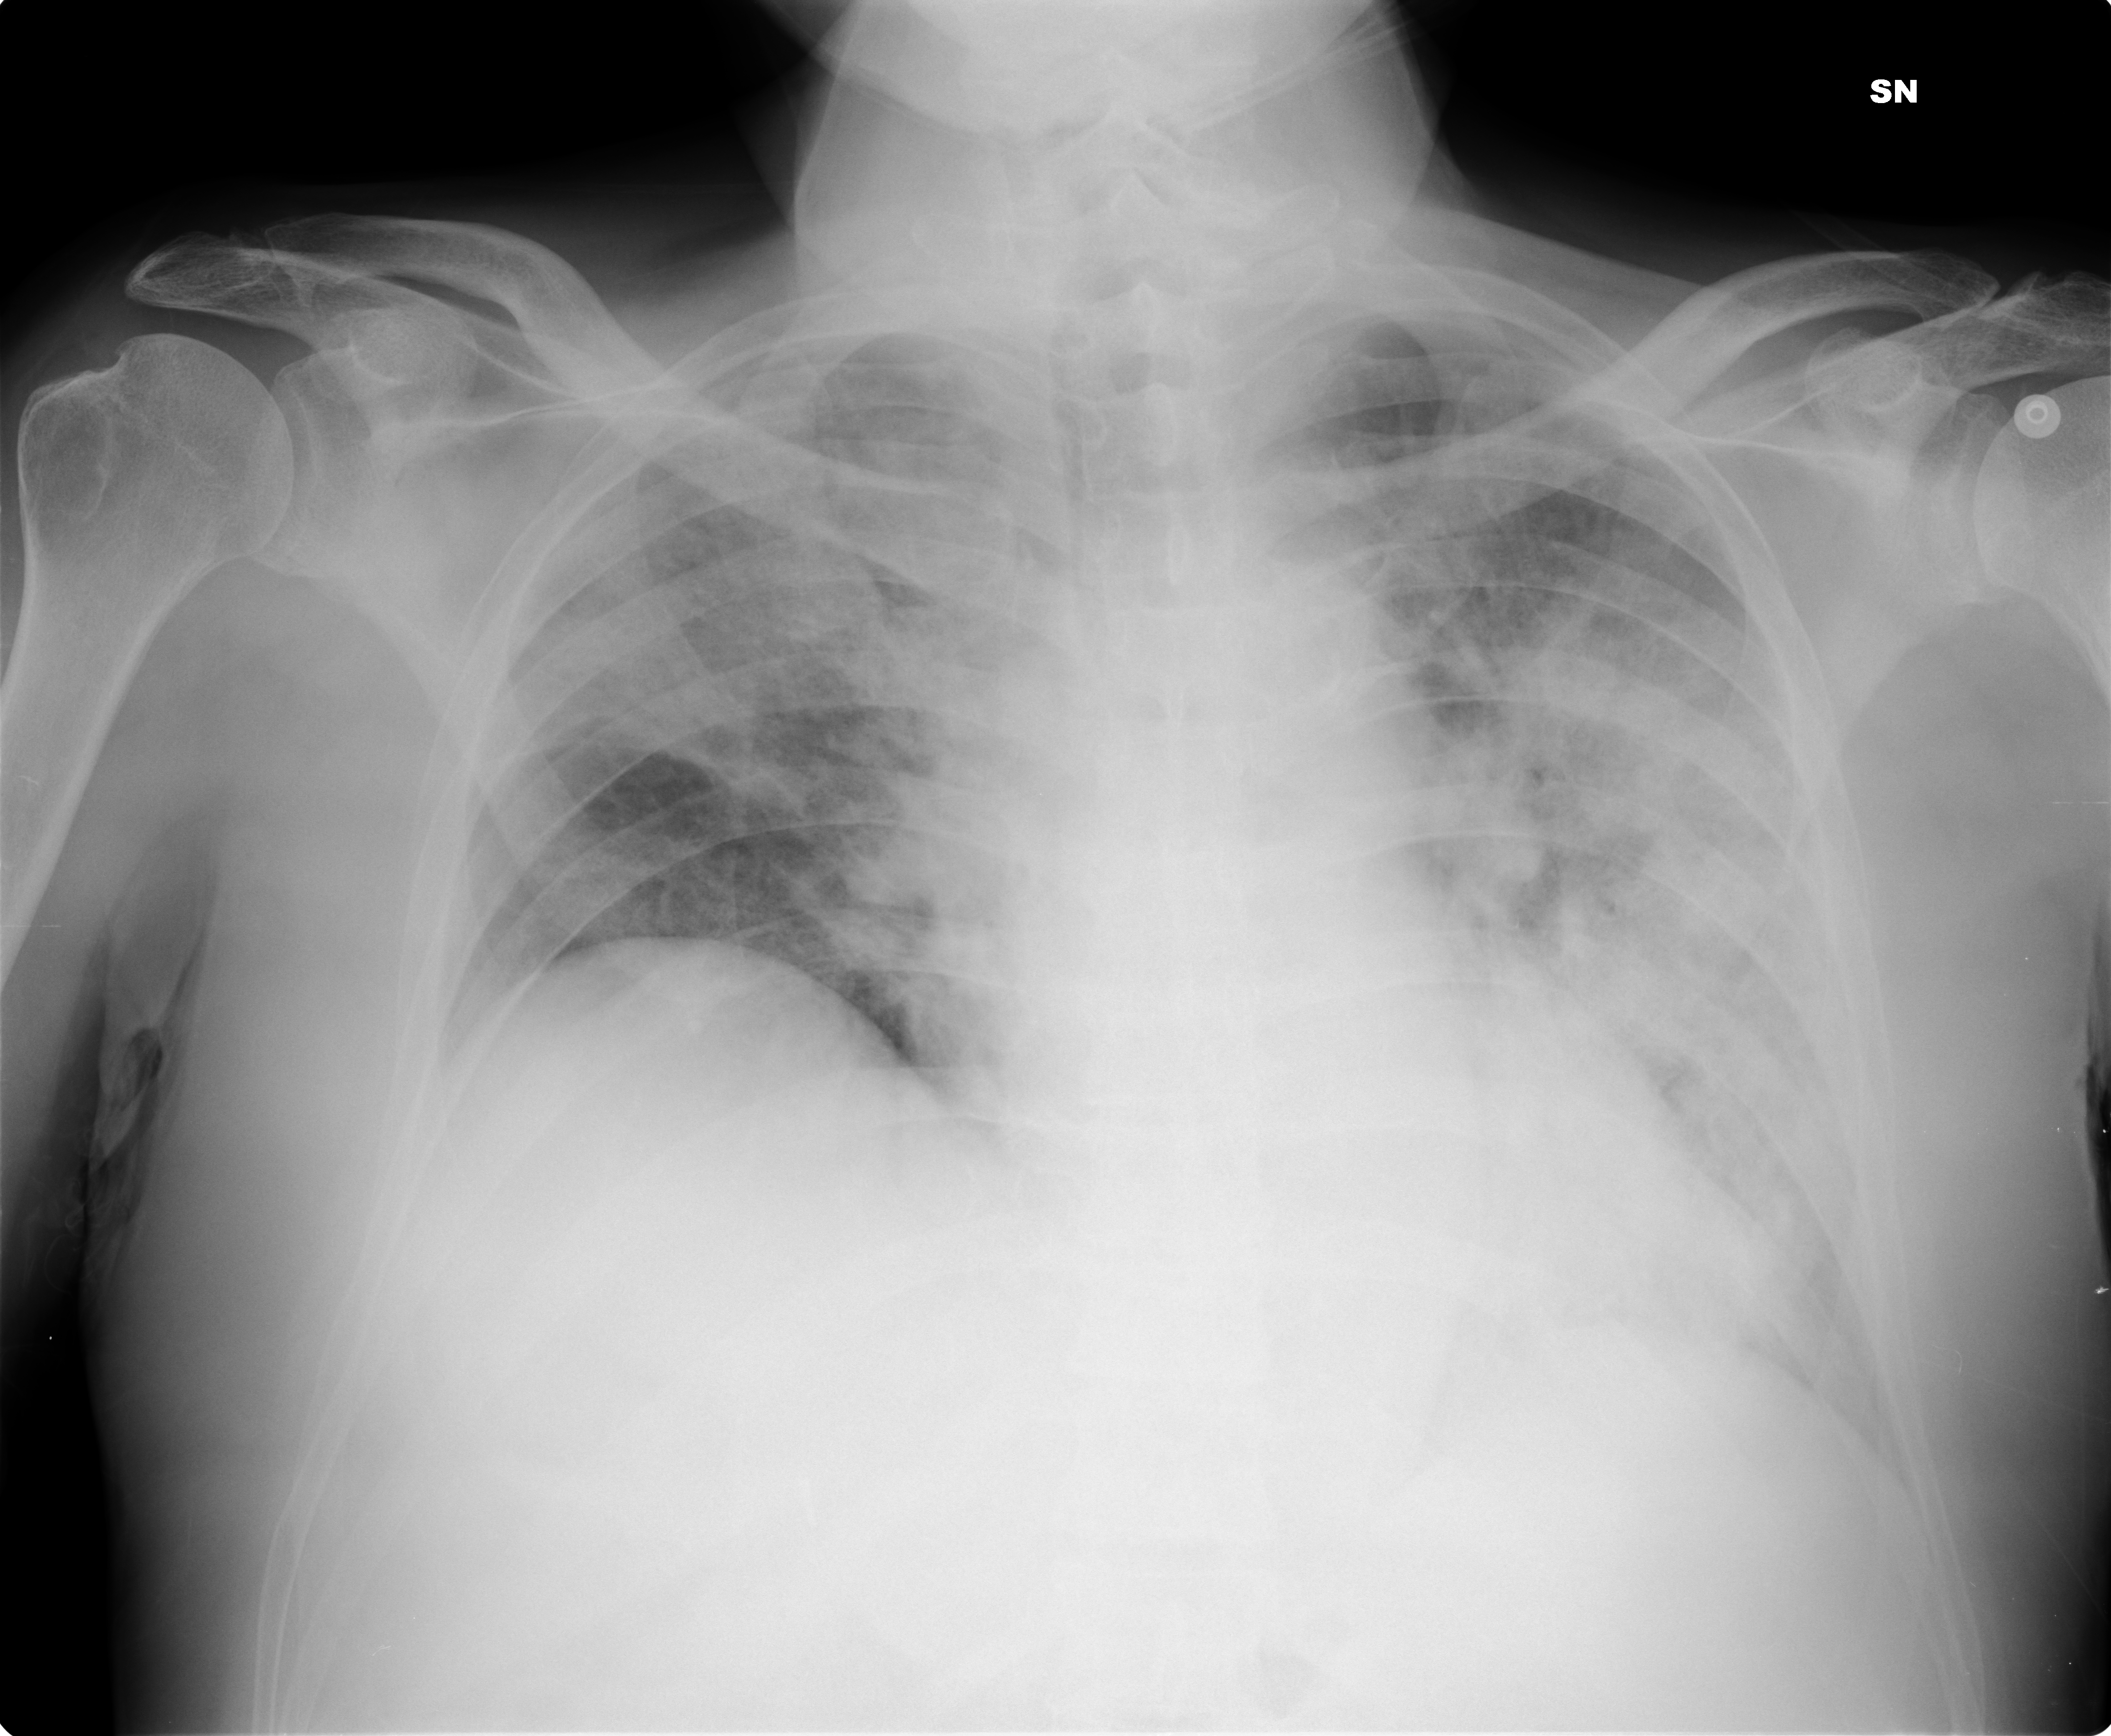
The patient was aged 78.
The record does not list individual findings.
{"study": "CXR", "patient_sex": "male", "sars_cov_2_swab": "positive (virus detected)", "radiologist_label": "abnormal (finding recorded)"}